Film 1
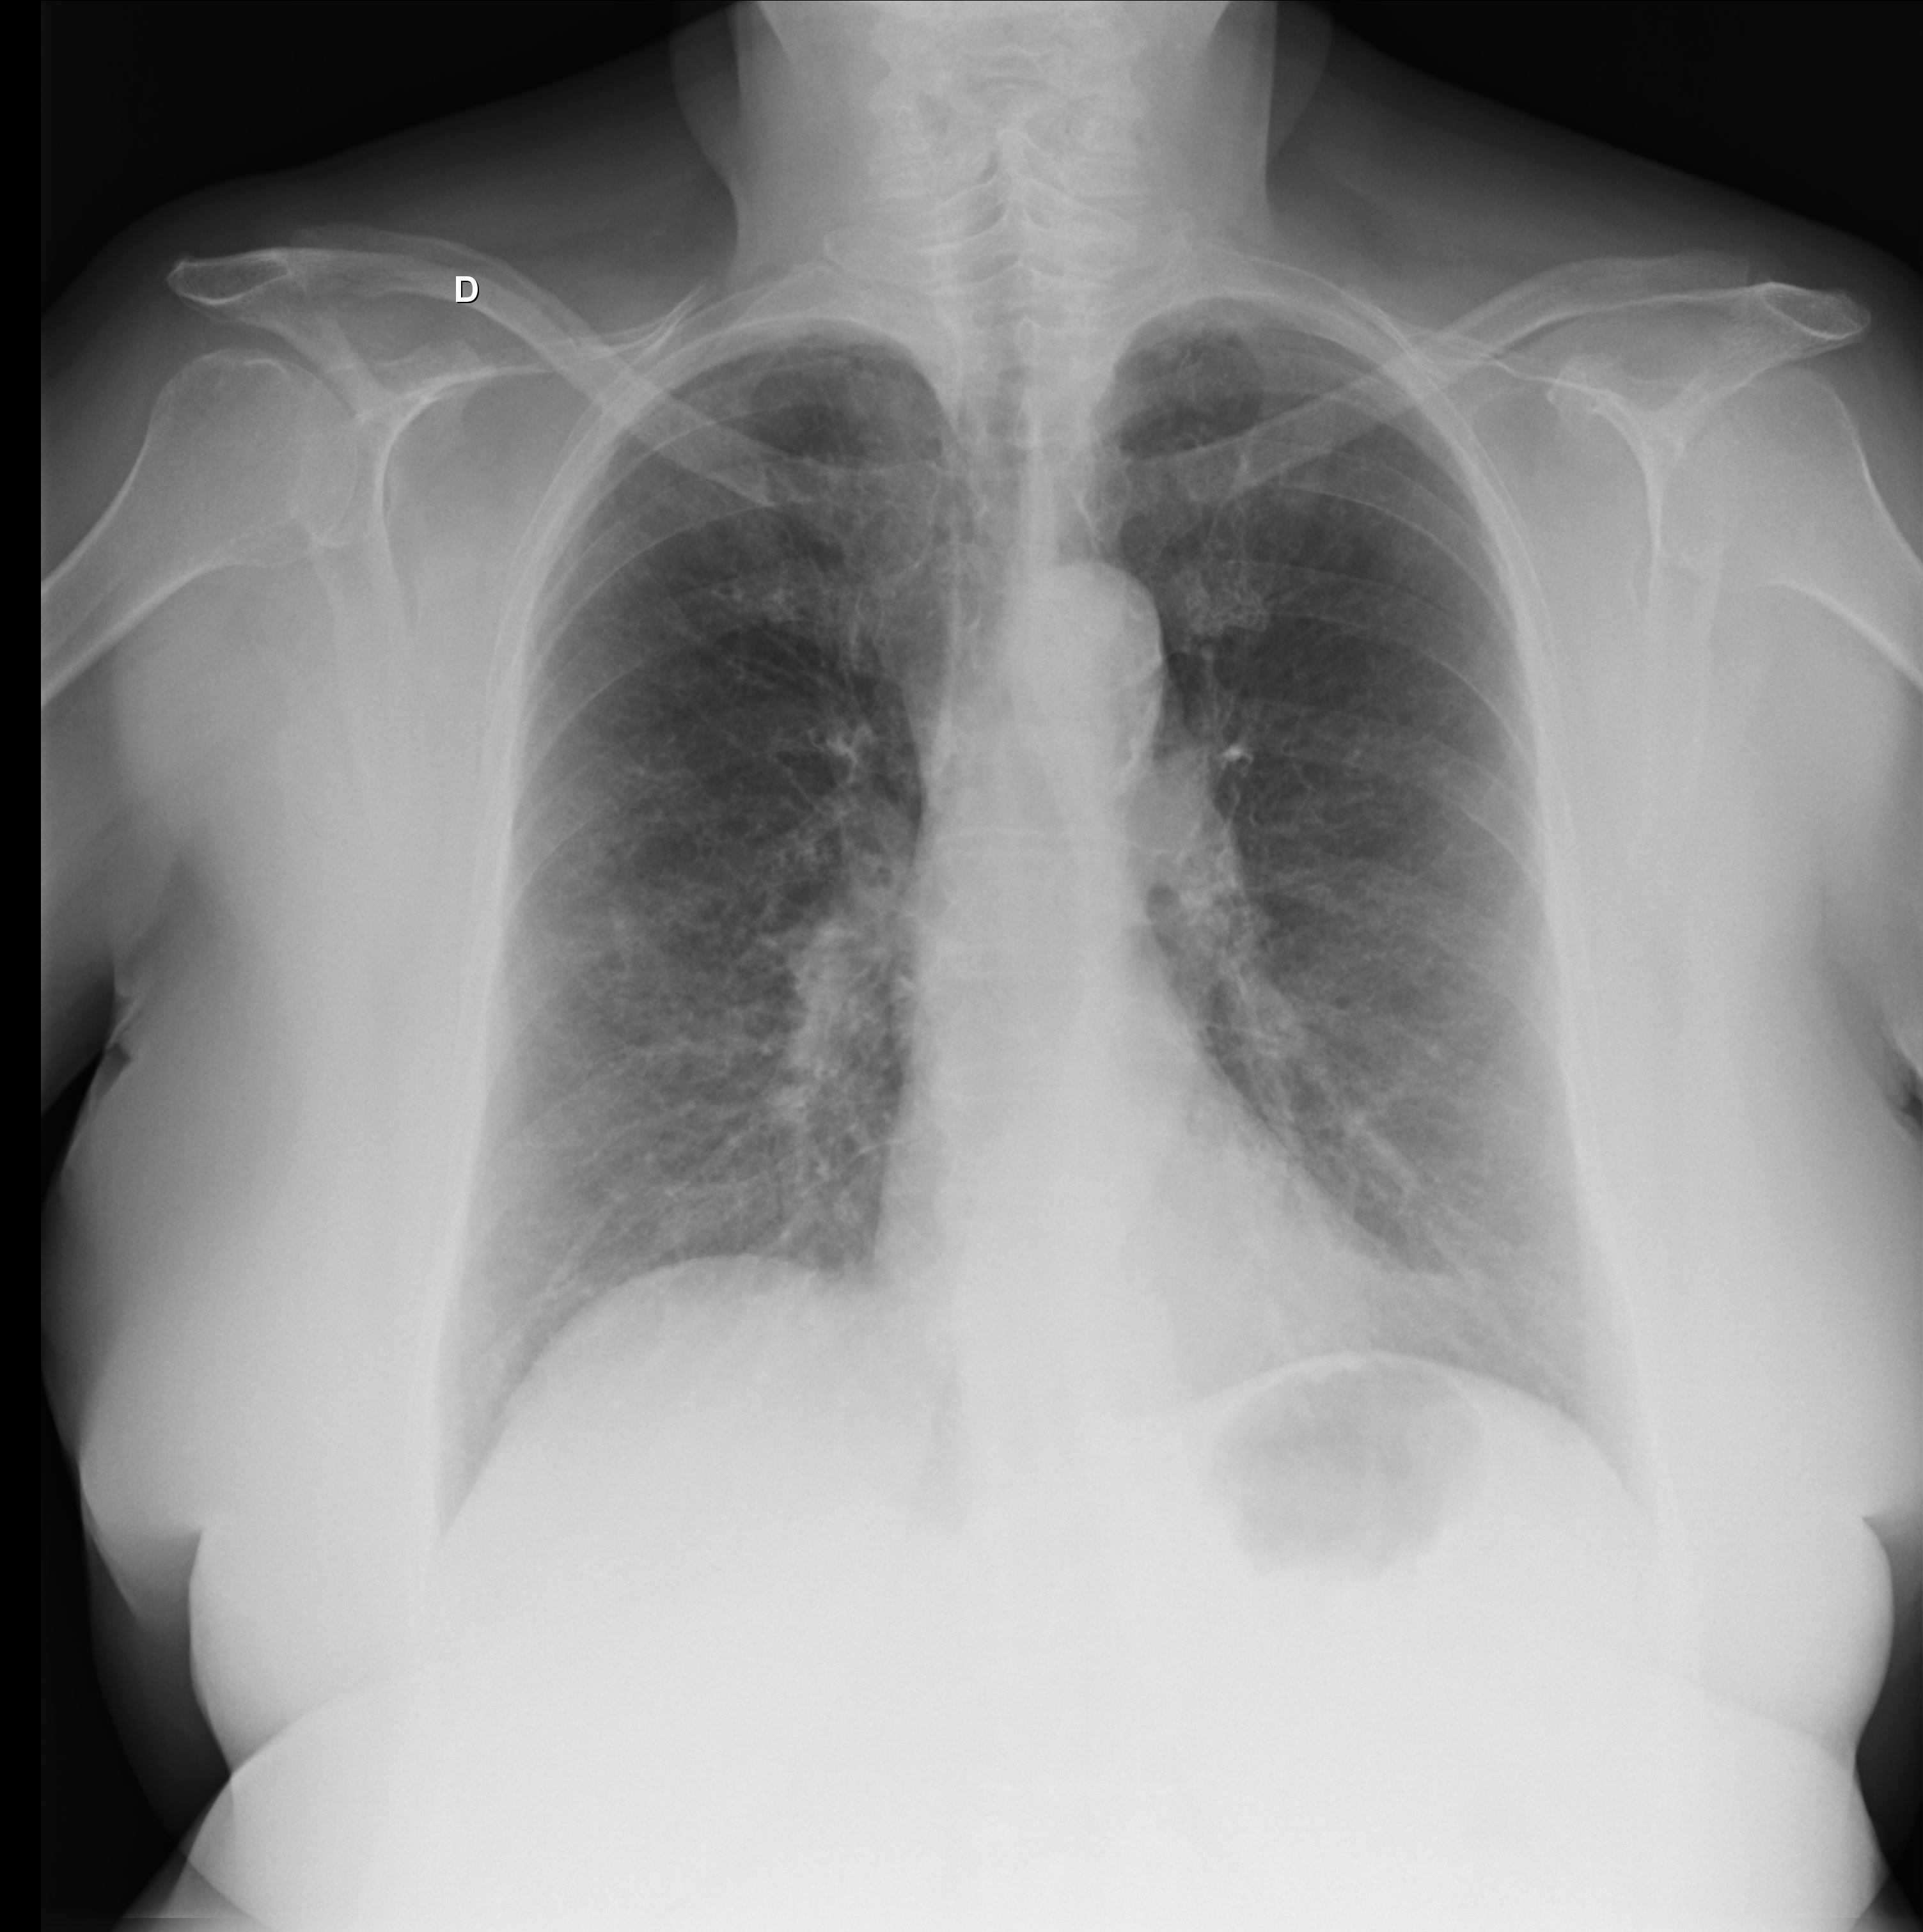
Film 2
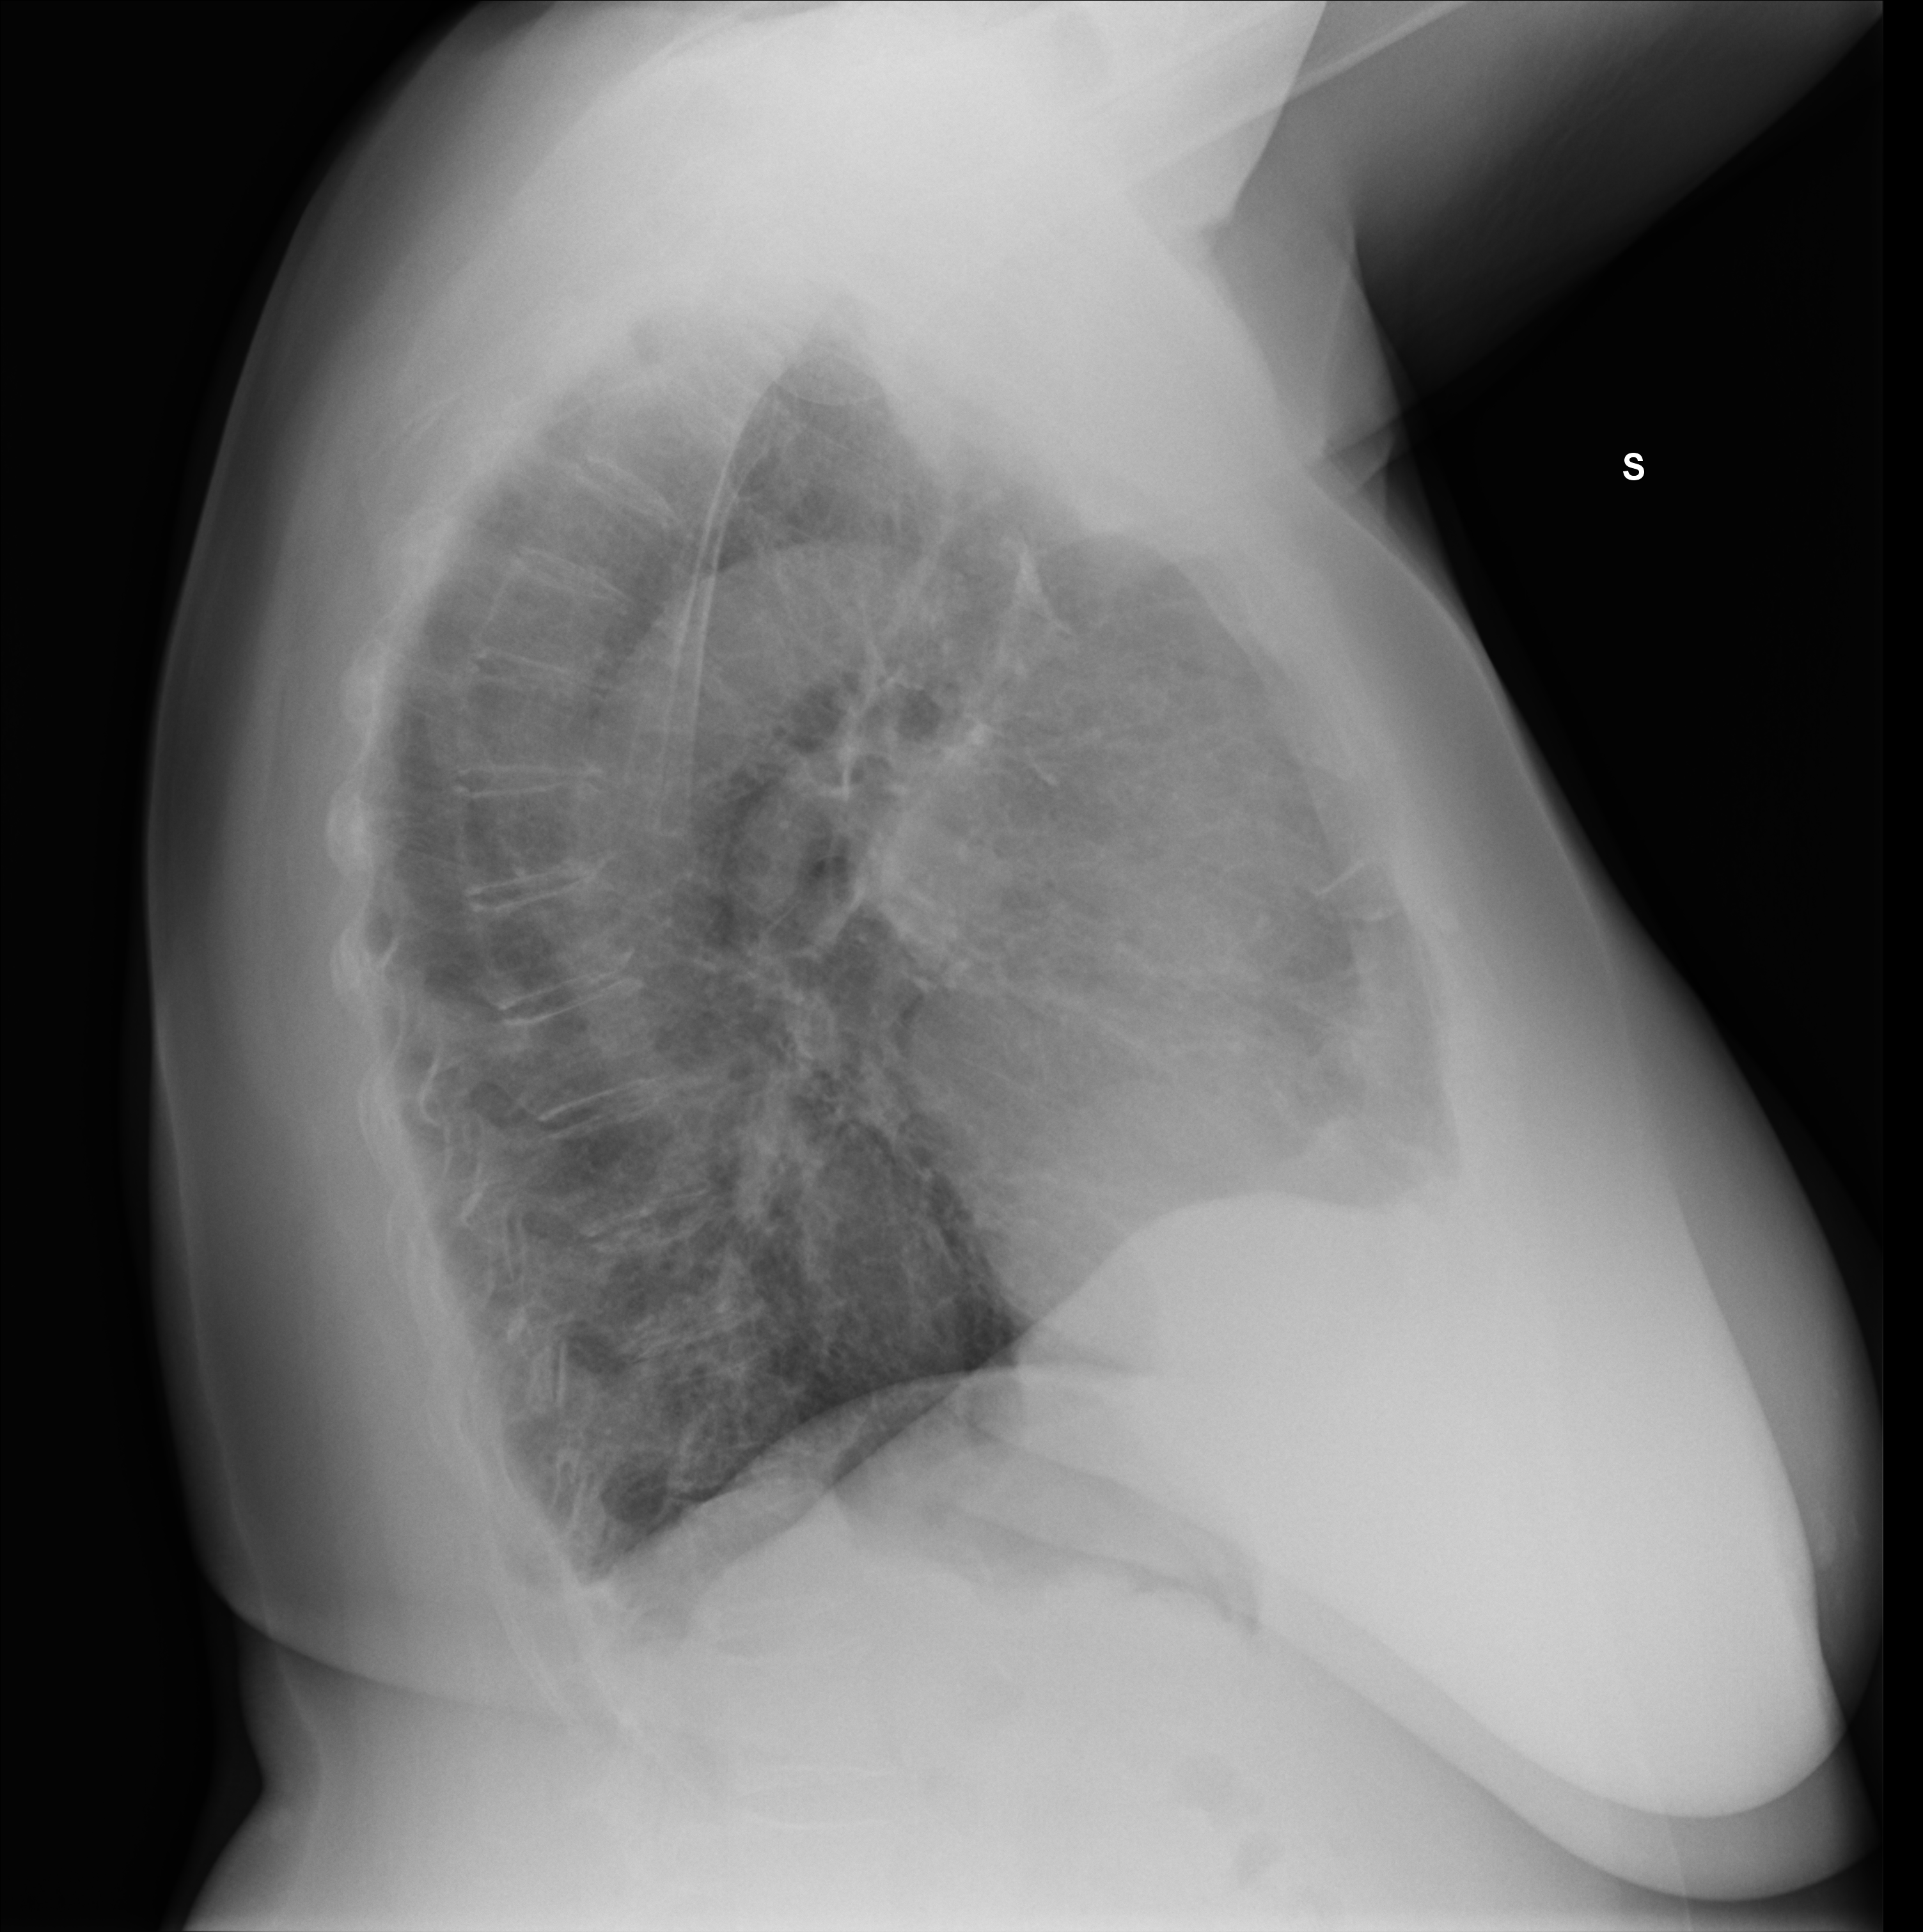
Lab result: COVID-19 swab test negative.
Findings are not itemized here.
Examination: chest radiography. Views: PA (Film 1), lateral (Film 2).
No apparent lung abnormality was recorded.